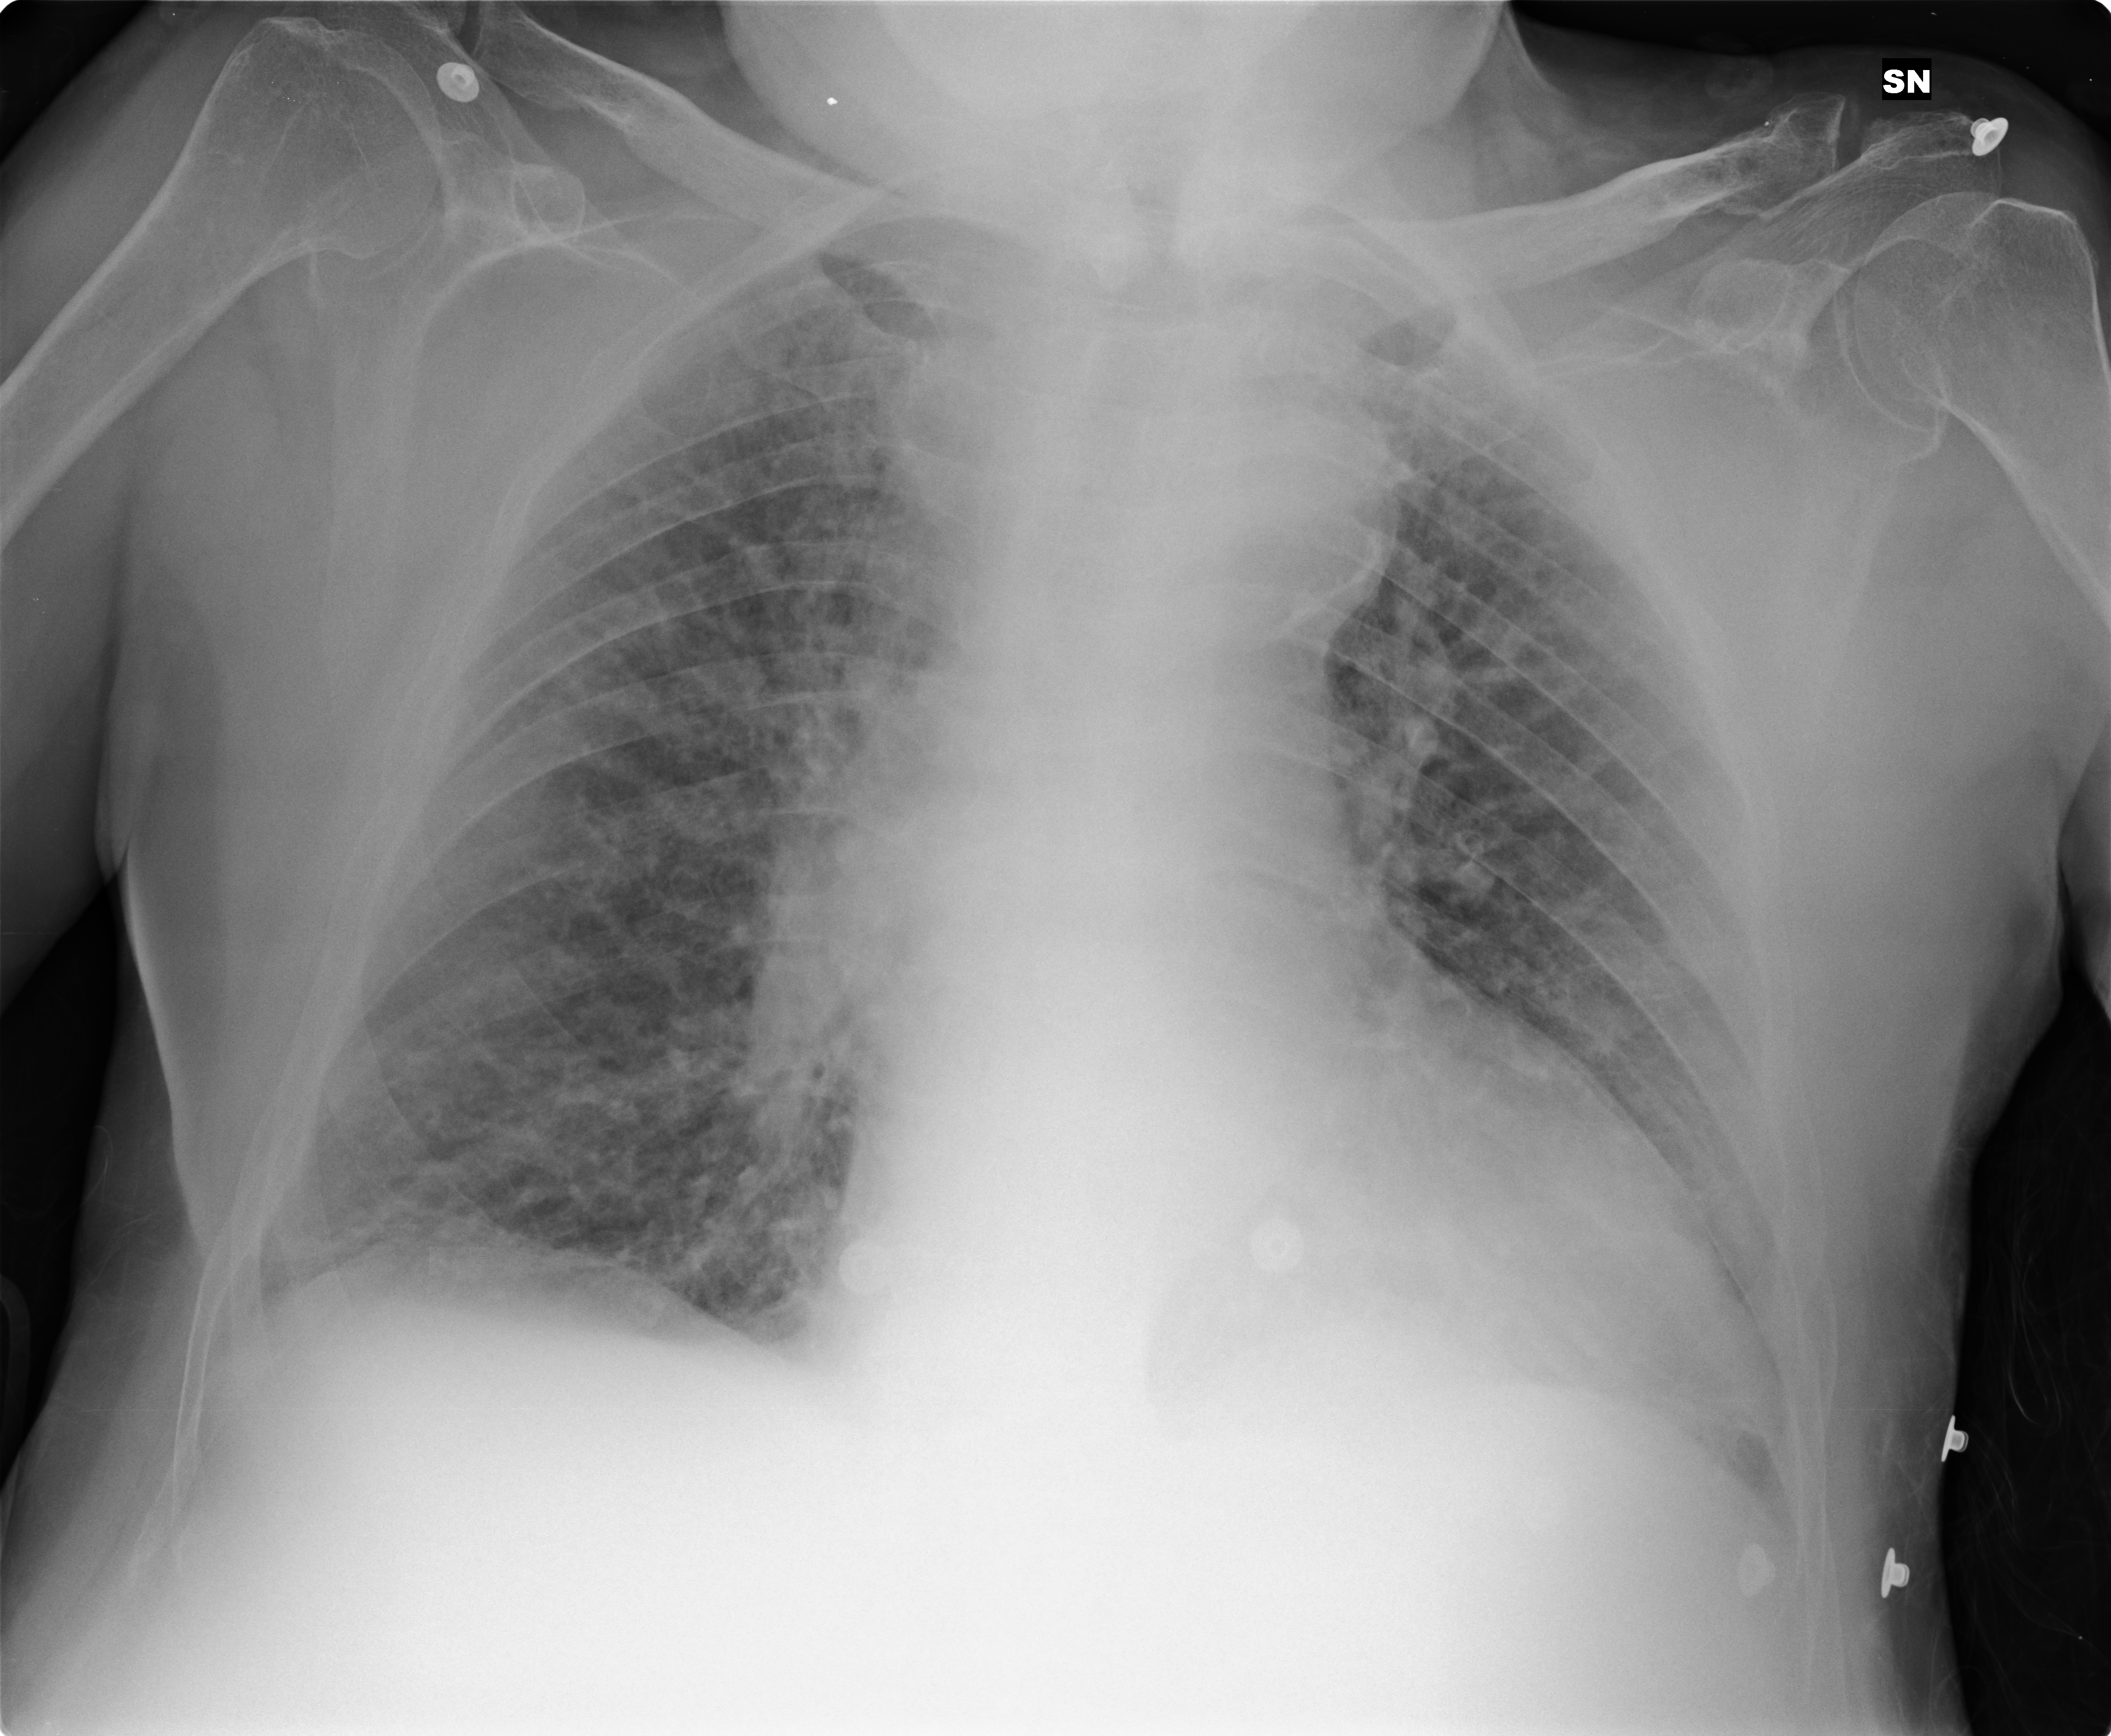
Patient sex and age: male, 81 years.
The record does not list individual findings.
Chest X-ray (CXR).
The patient tested positive for COVID-19 on a nasopharyngeal swab.